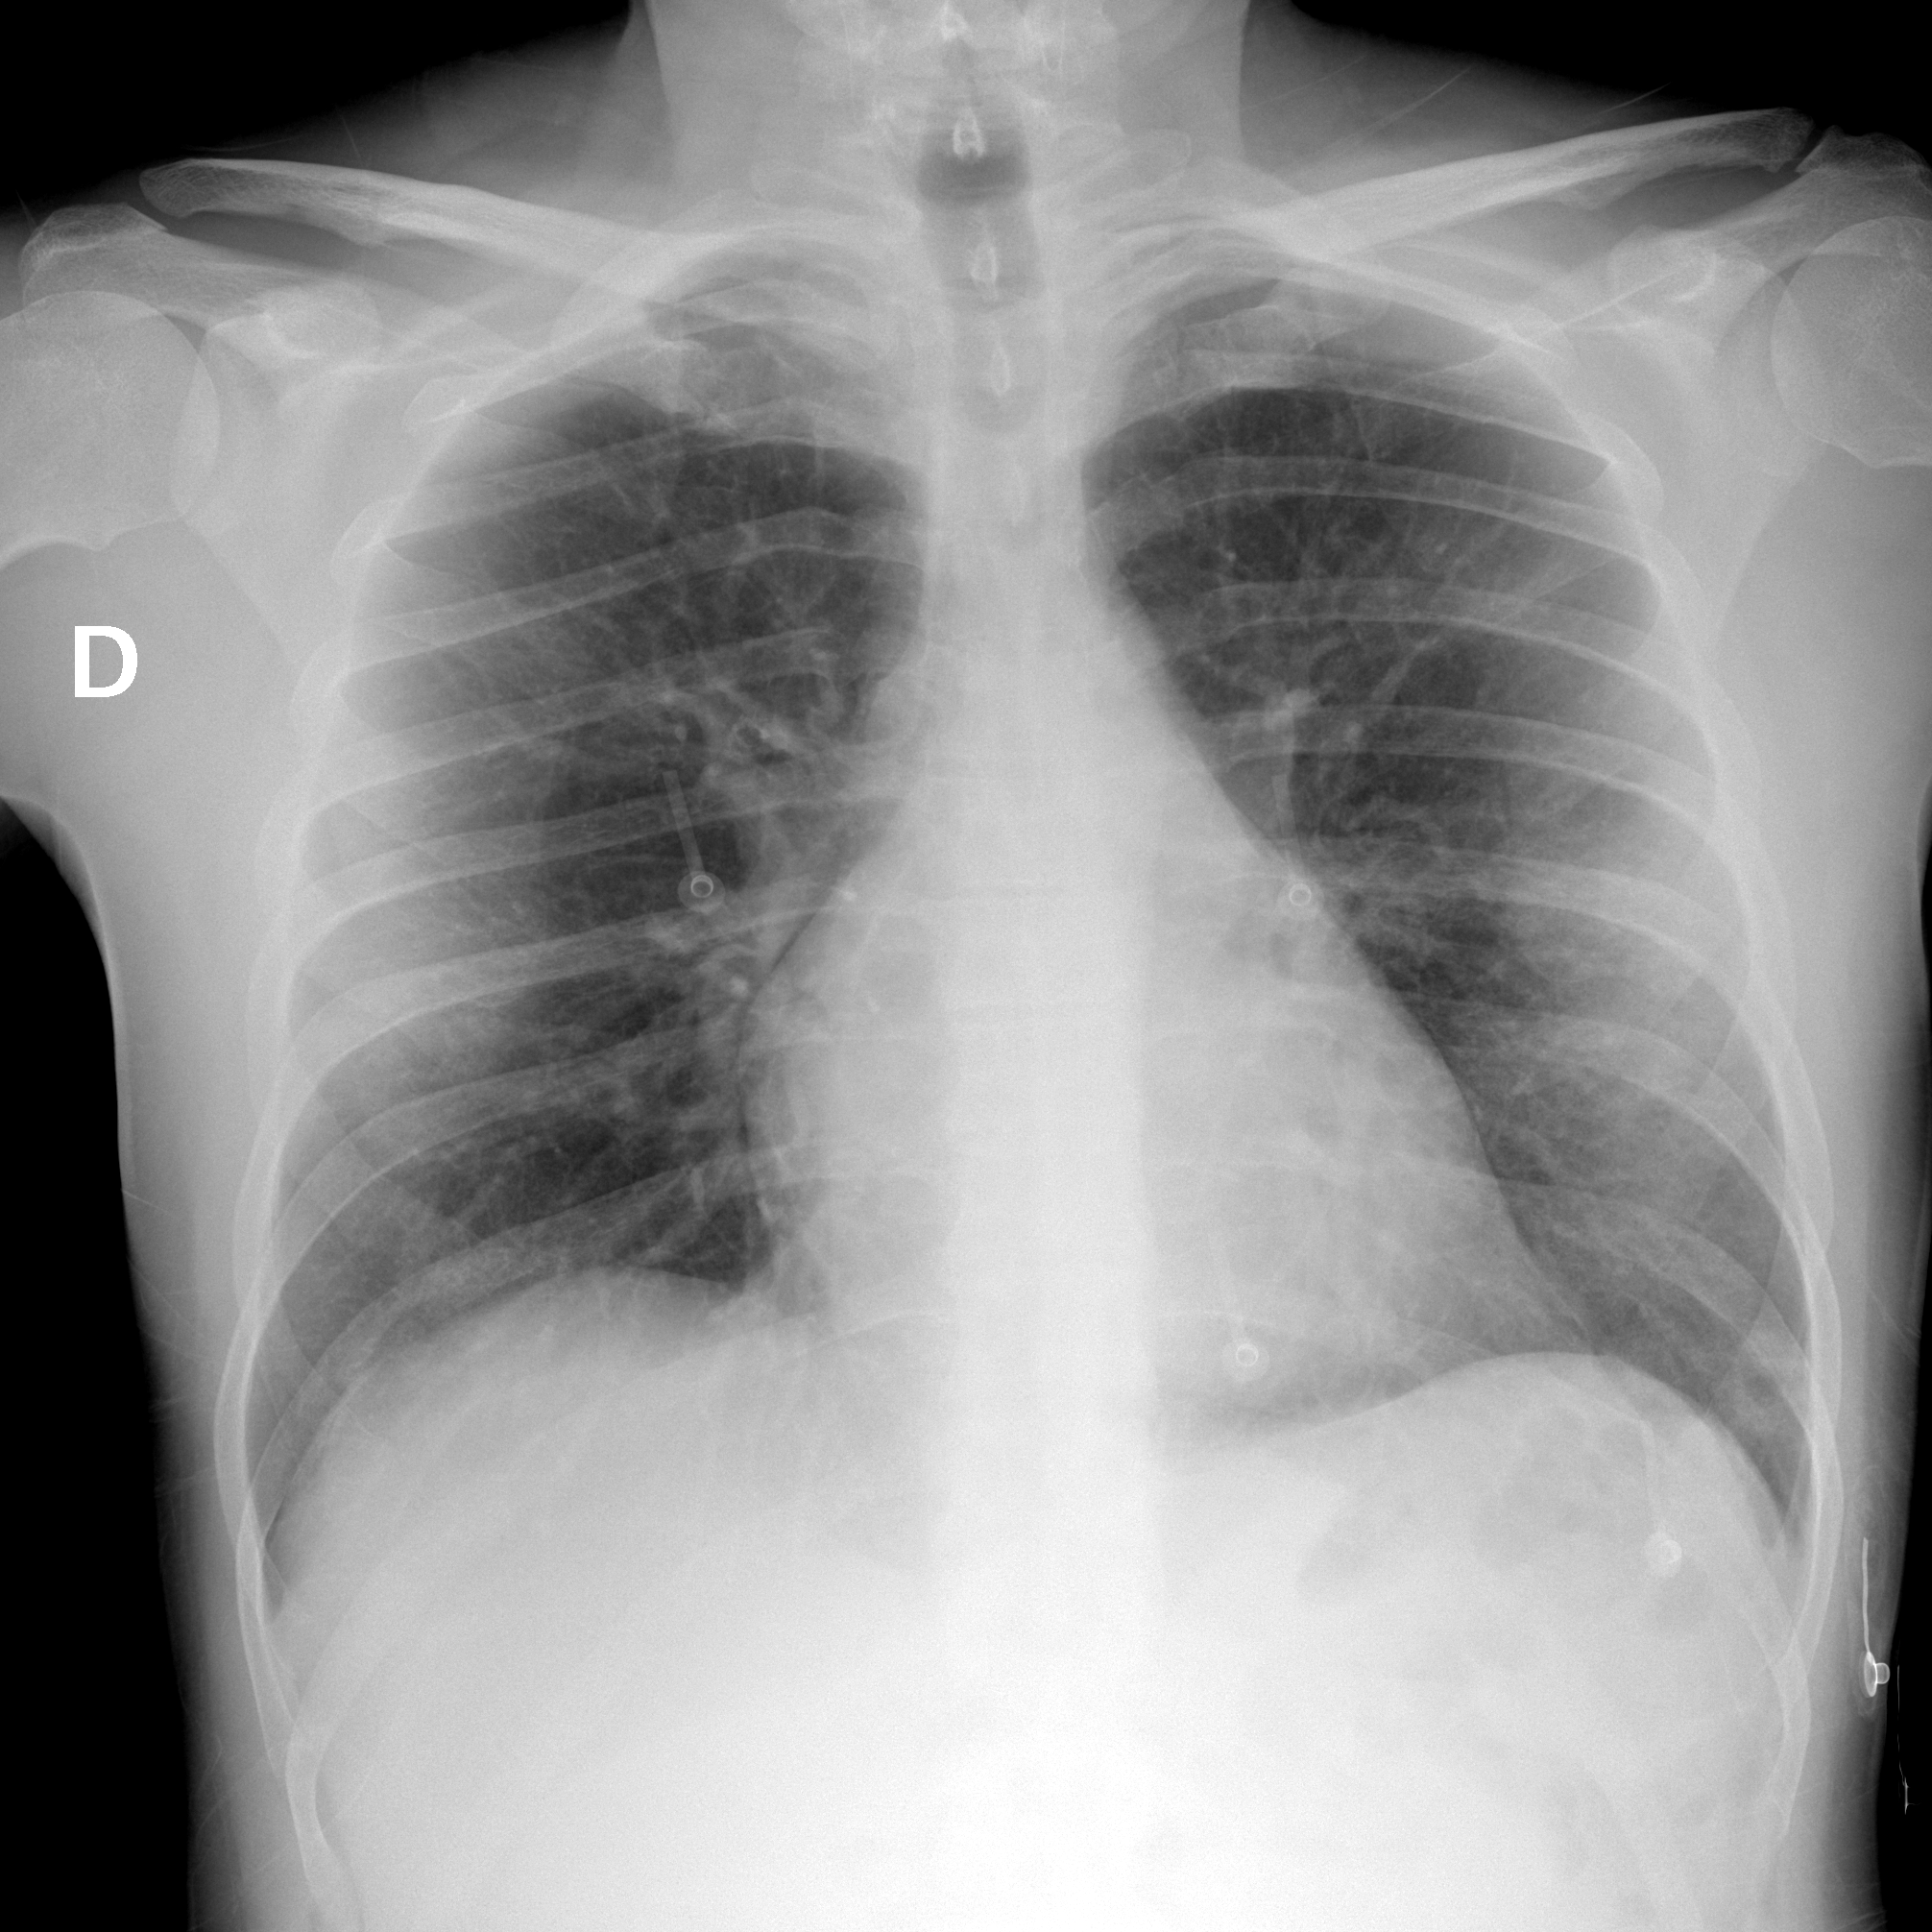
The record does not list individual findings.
This is a chest radiograph in the AP (anteroposterior) projection.
A nasopharyngeal swab confirmed SARS-CoV-2 infection in this patient.